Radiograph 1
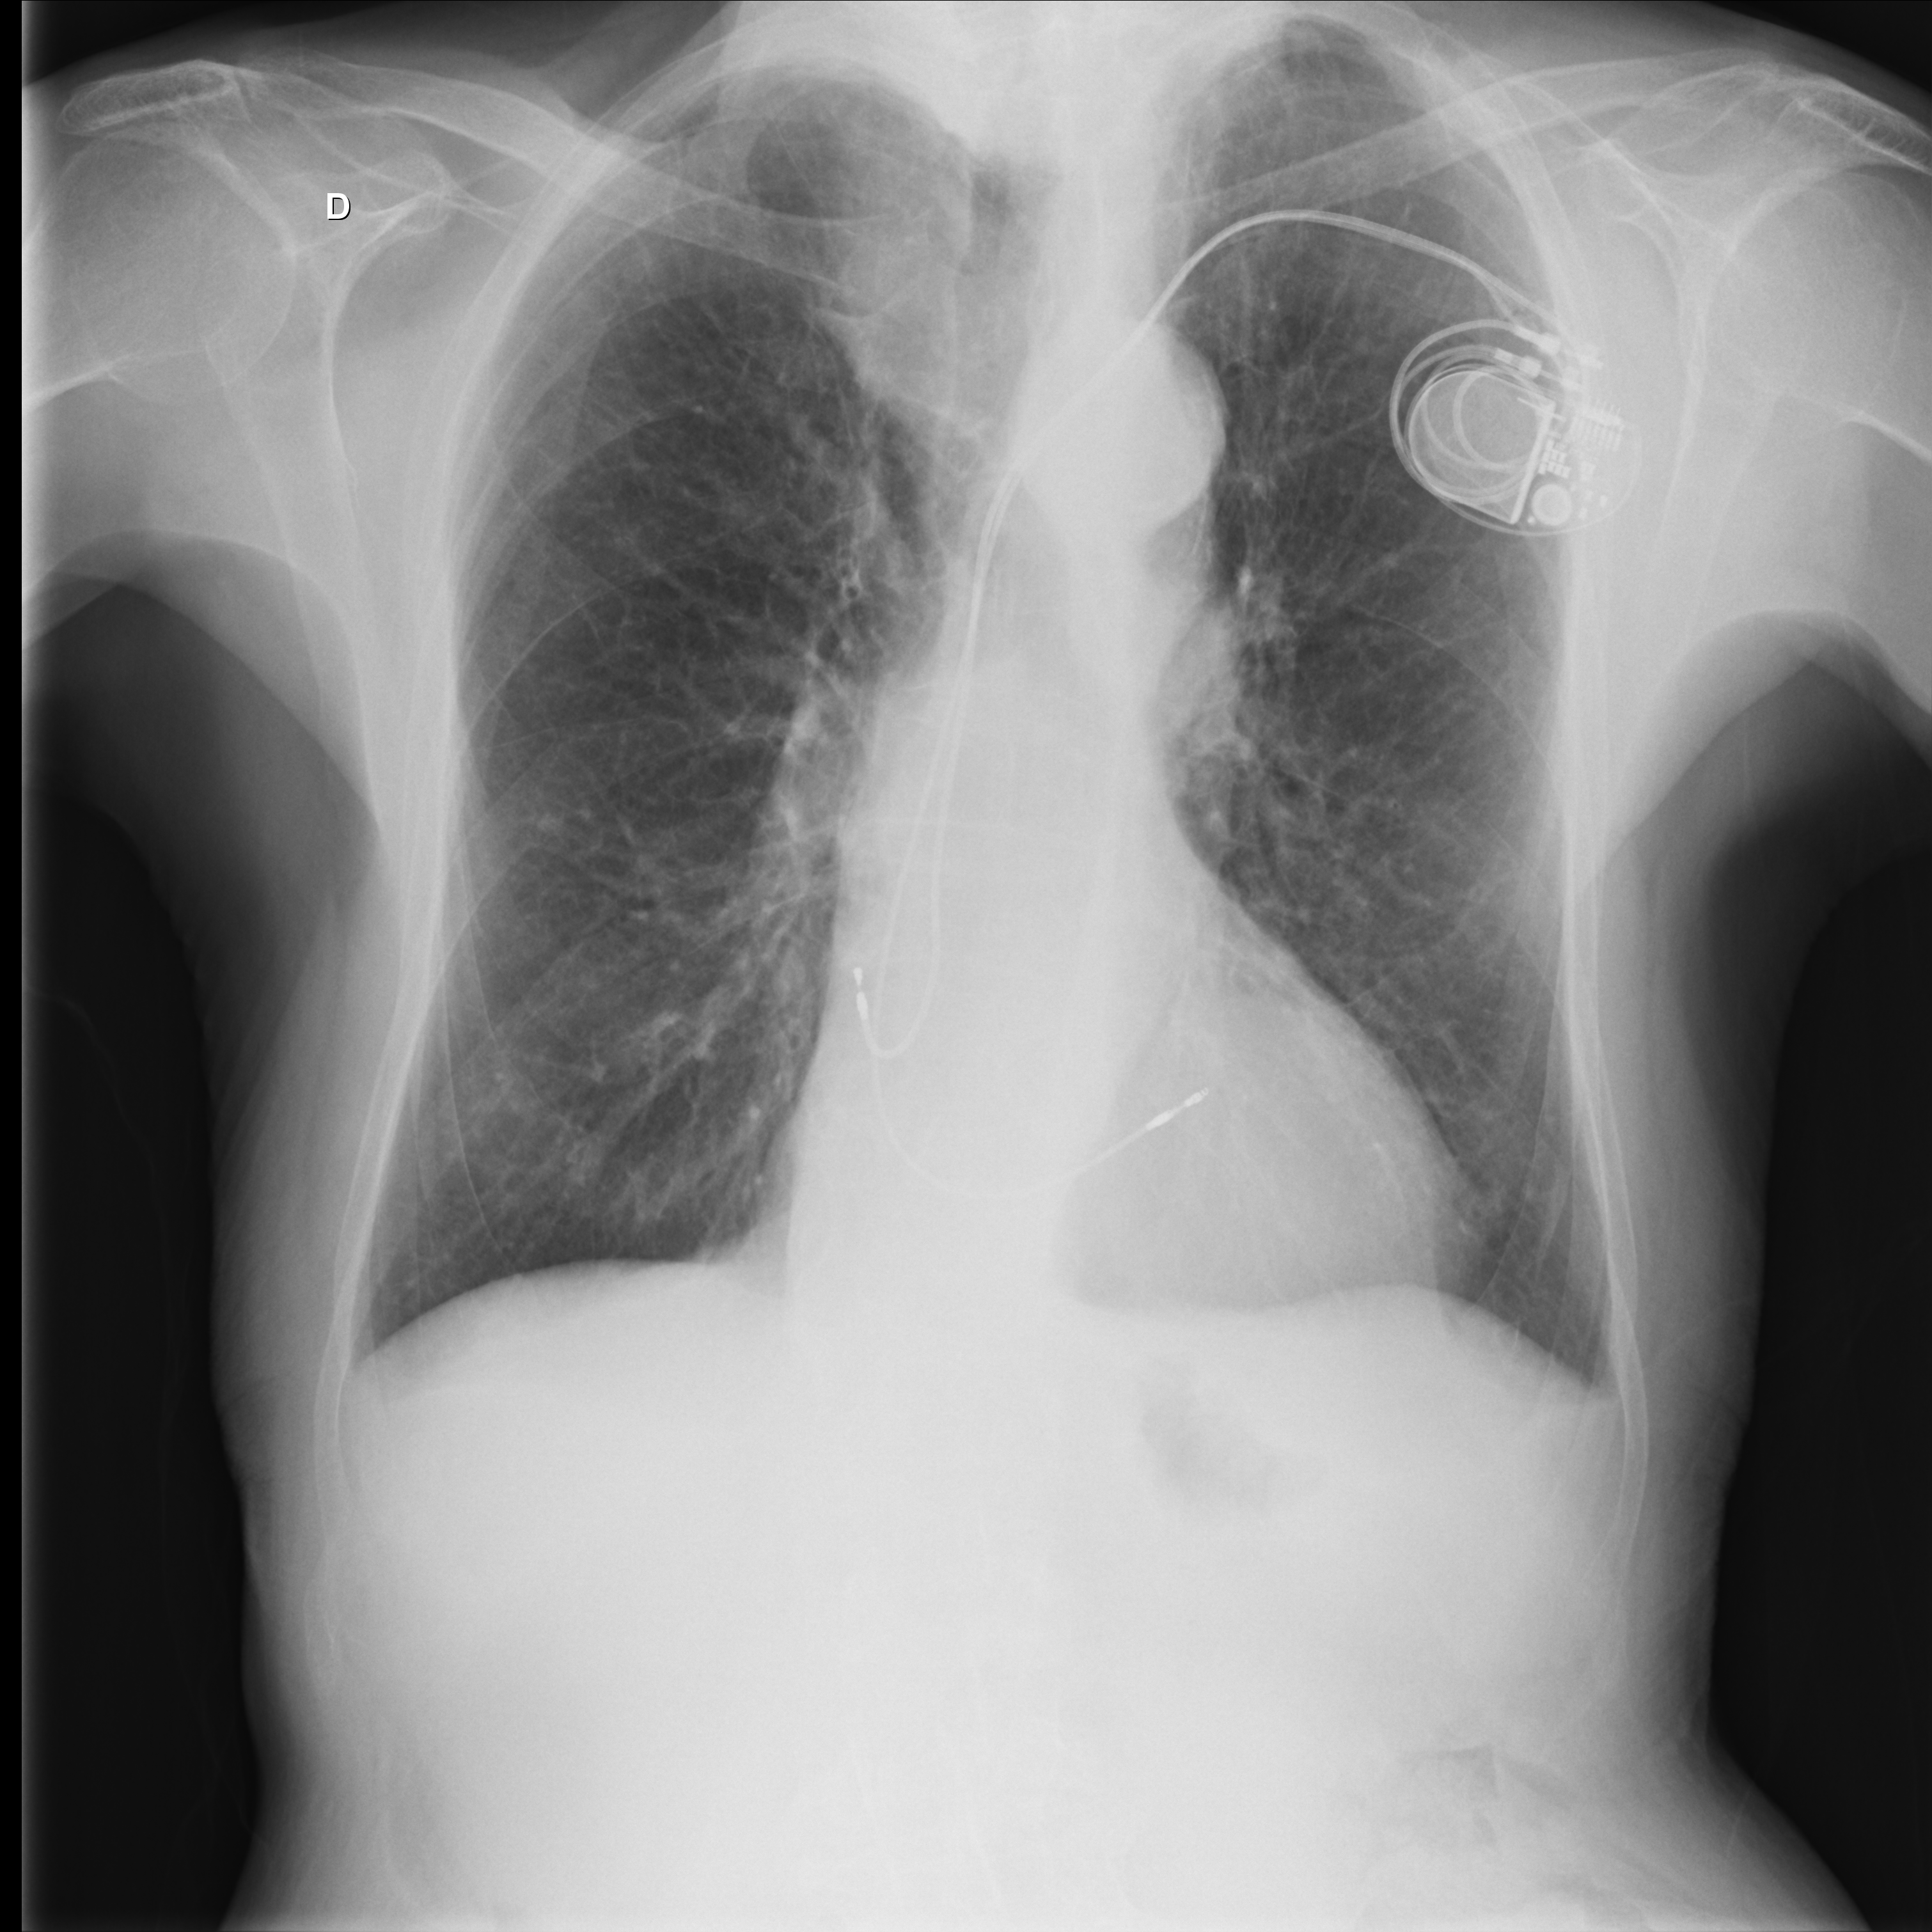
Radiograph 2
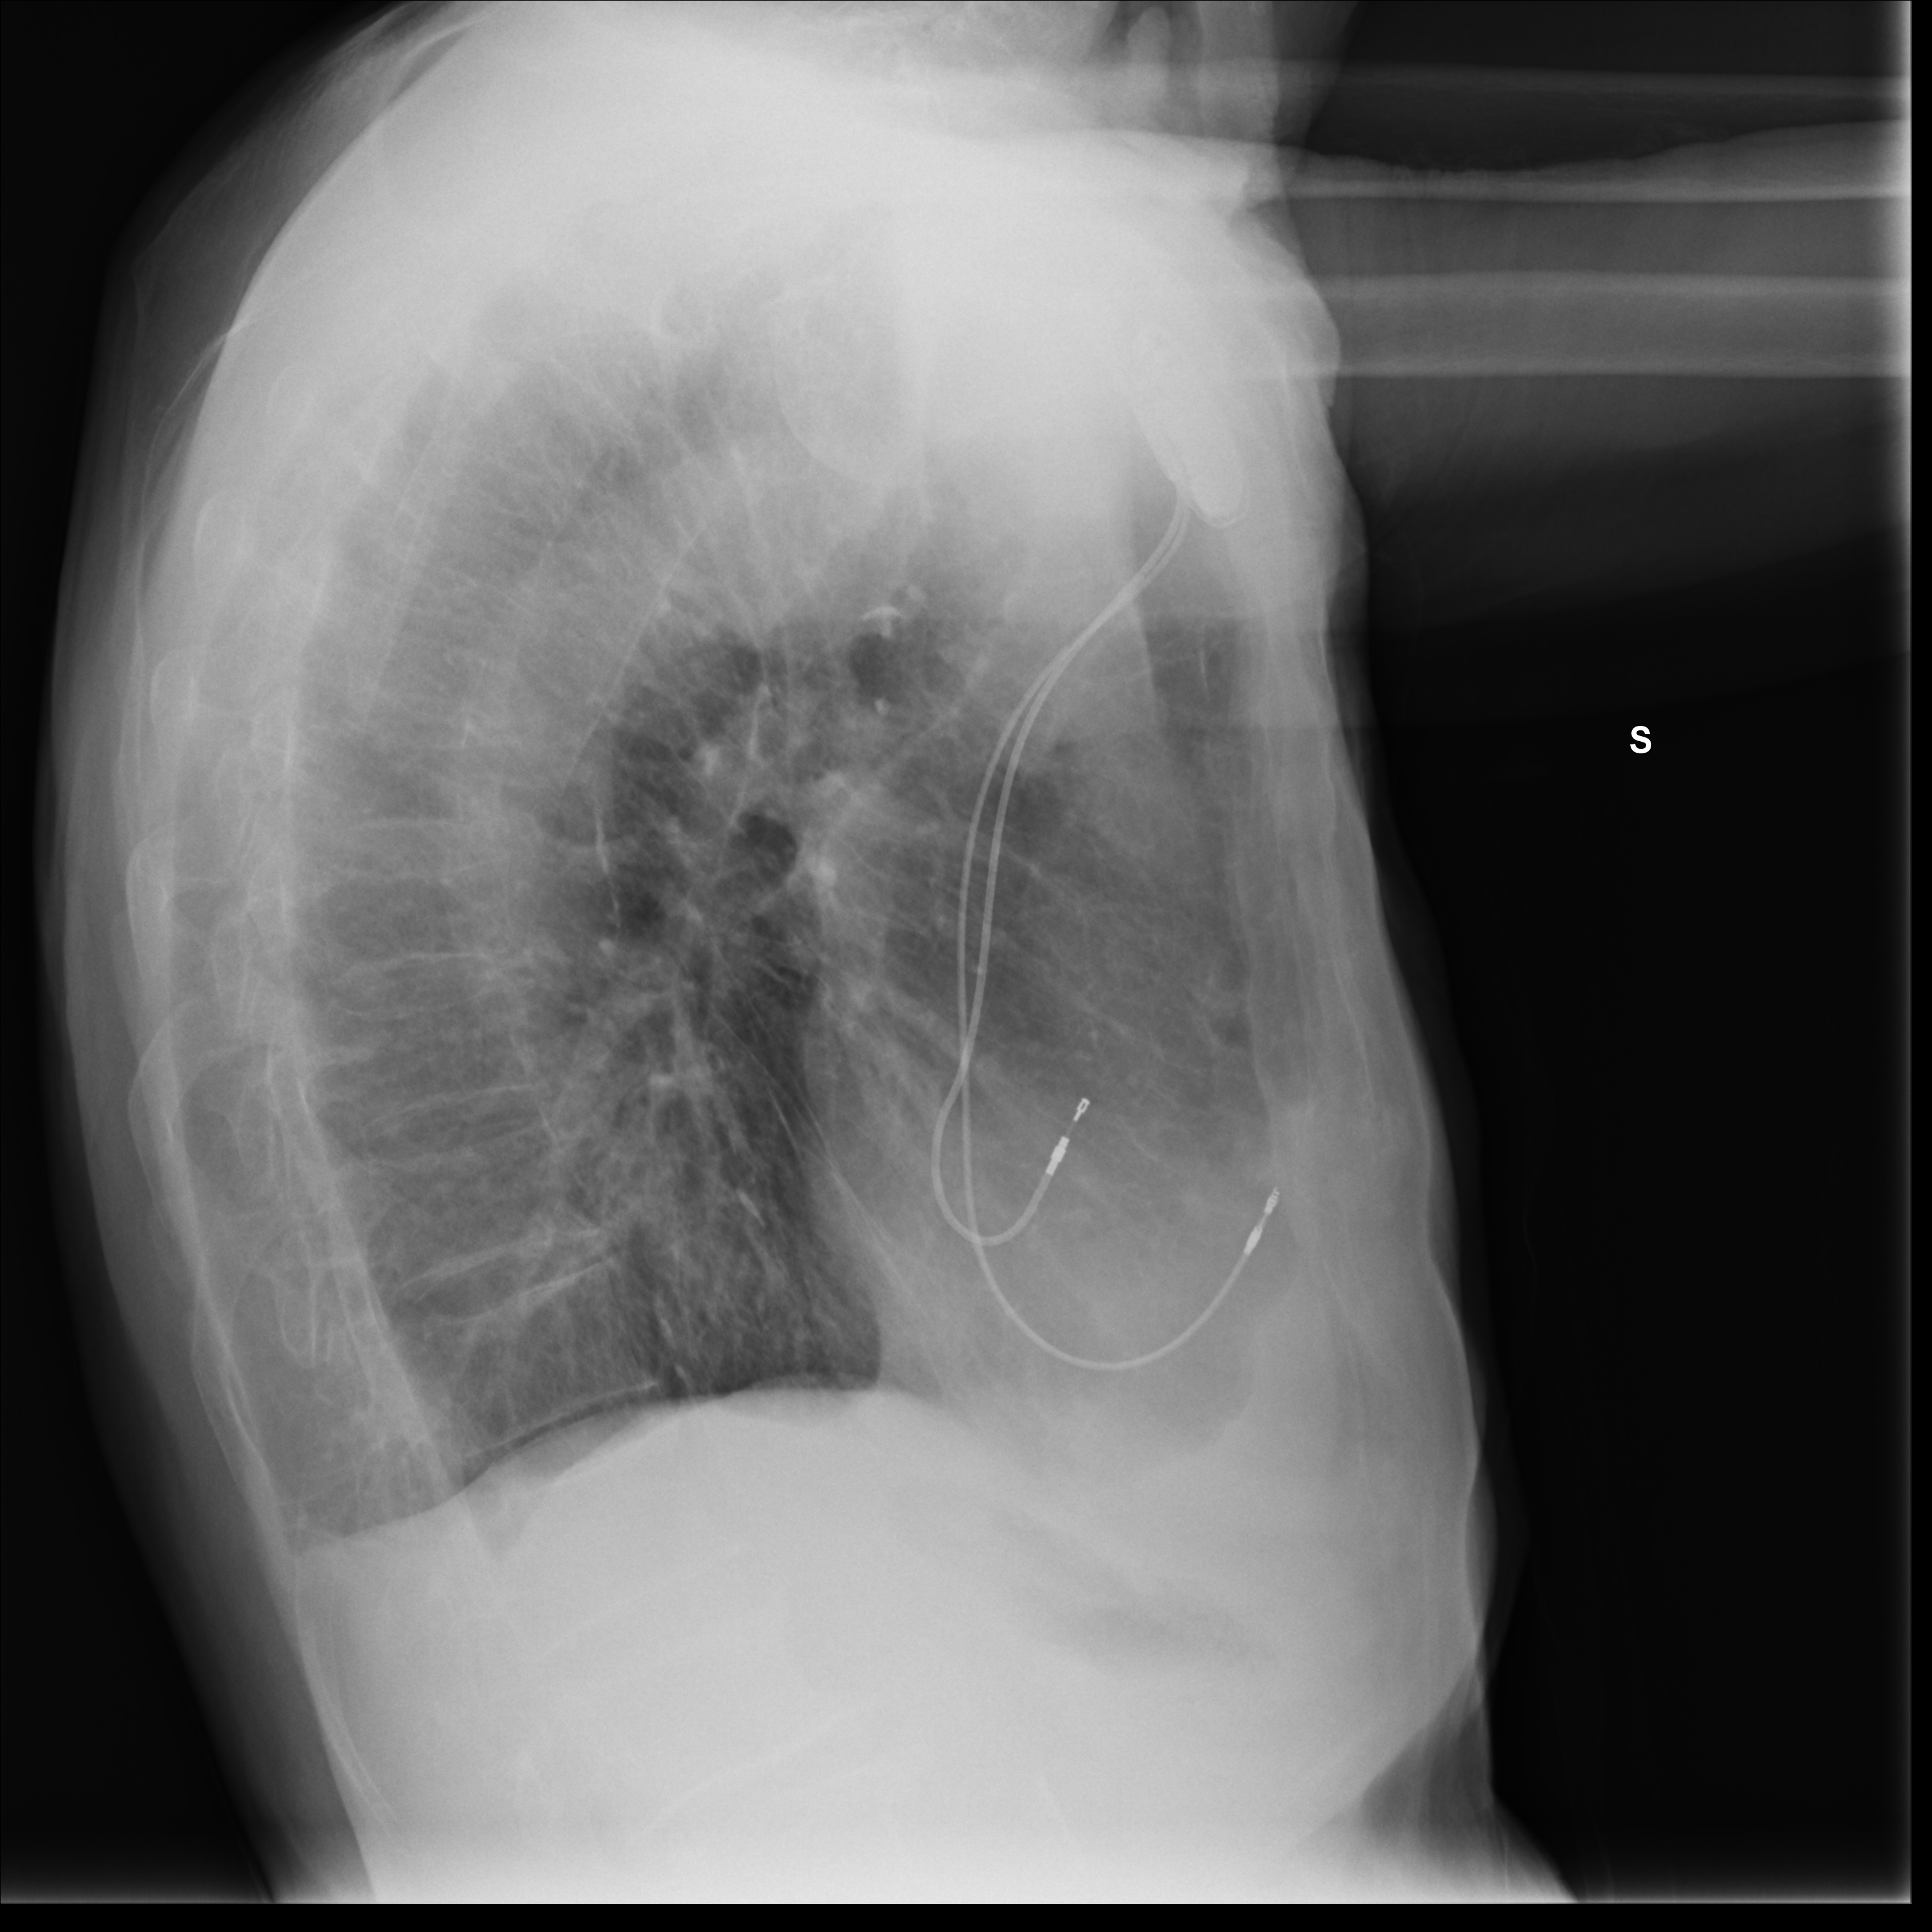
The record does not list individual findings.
Two chest films of the same patient: PA (Radiograph 1), lateral (Radiograph 2).
LABORATORY (SARS-CoV-2, nasopharyngeal swab):
Negative.
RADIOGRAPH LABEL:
Abnormal (finding recorded).